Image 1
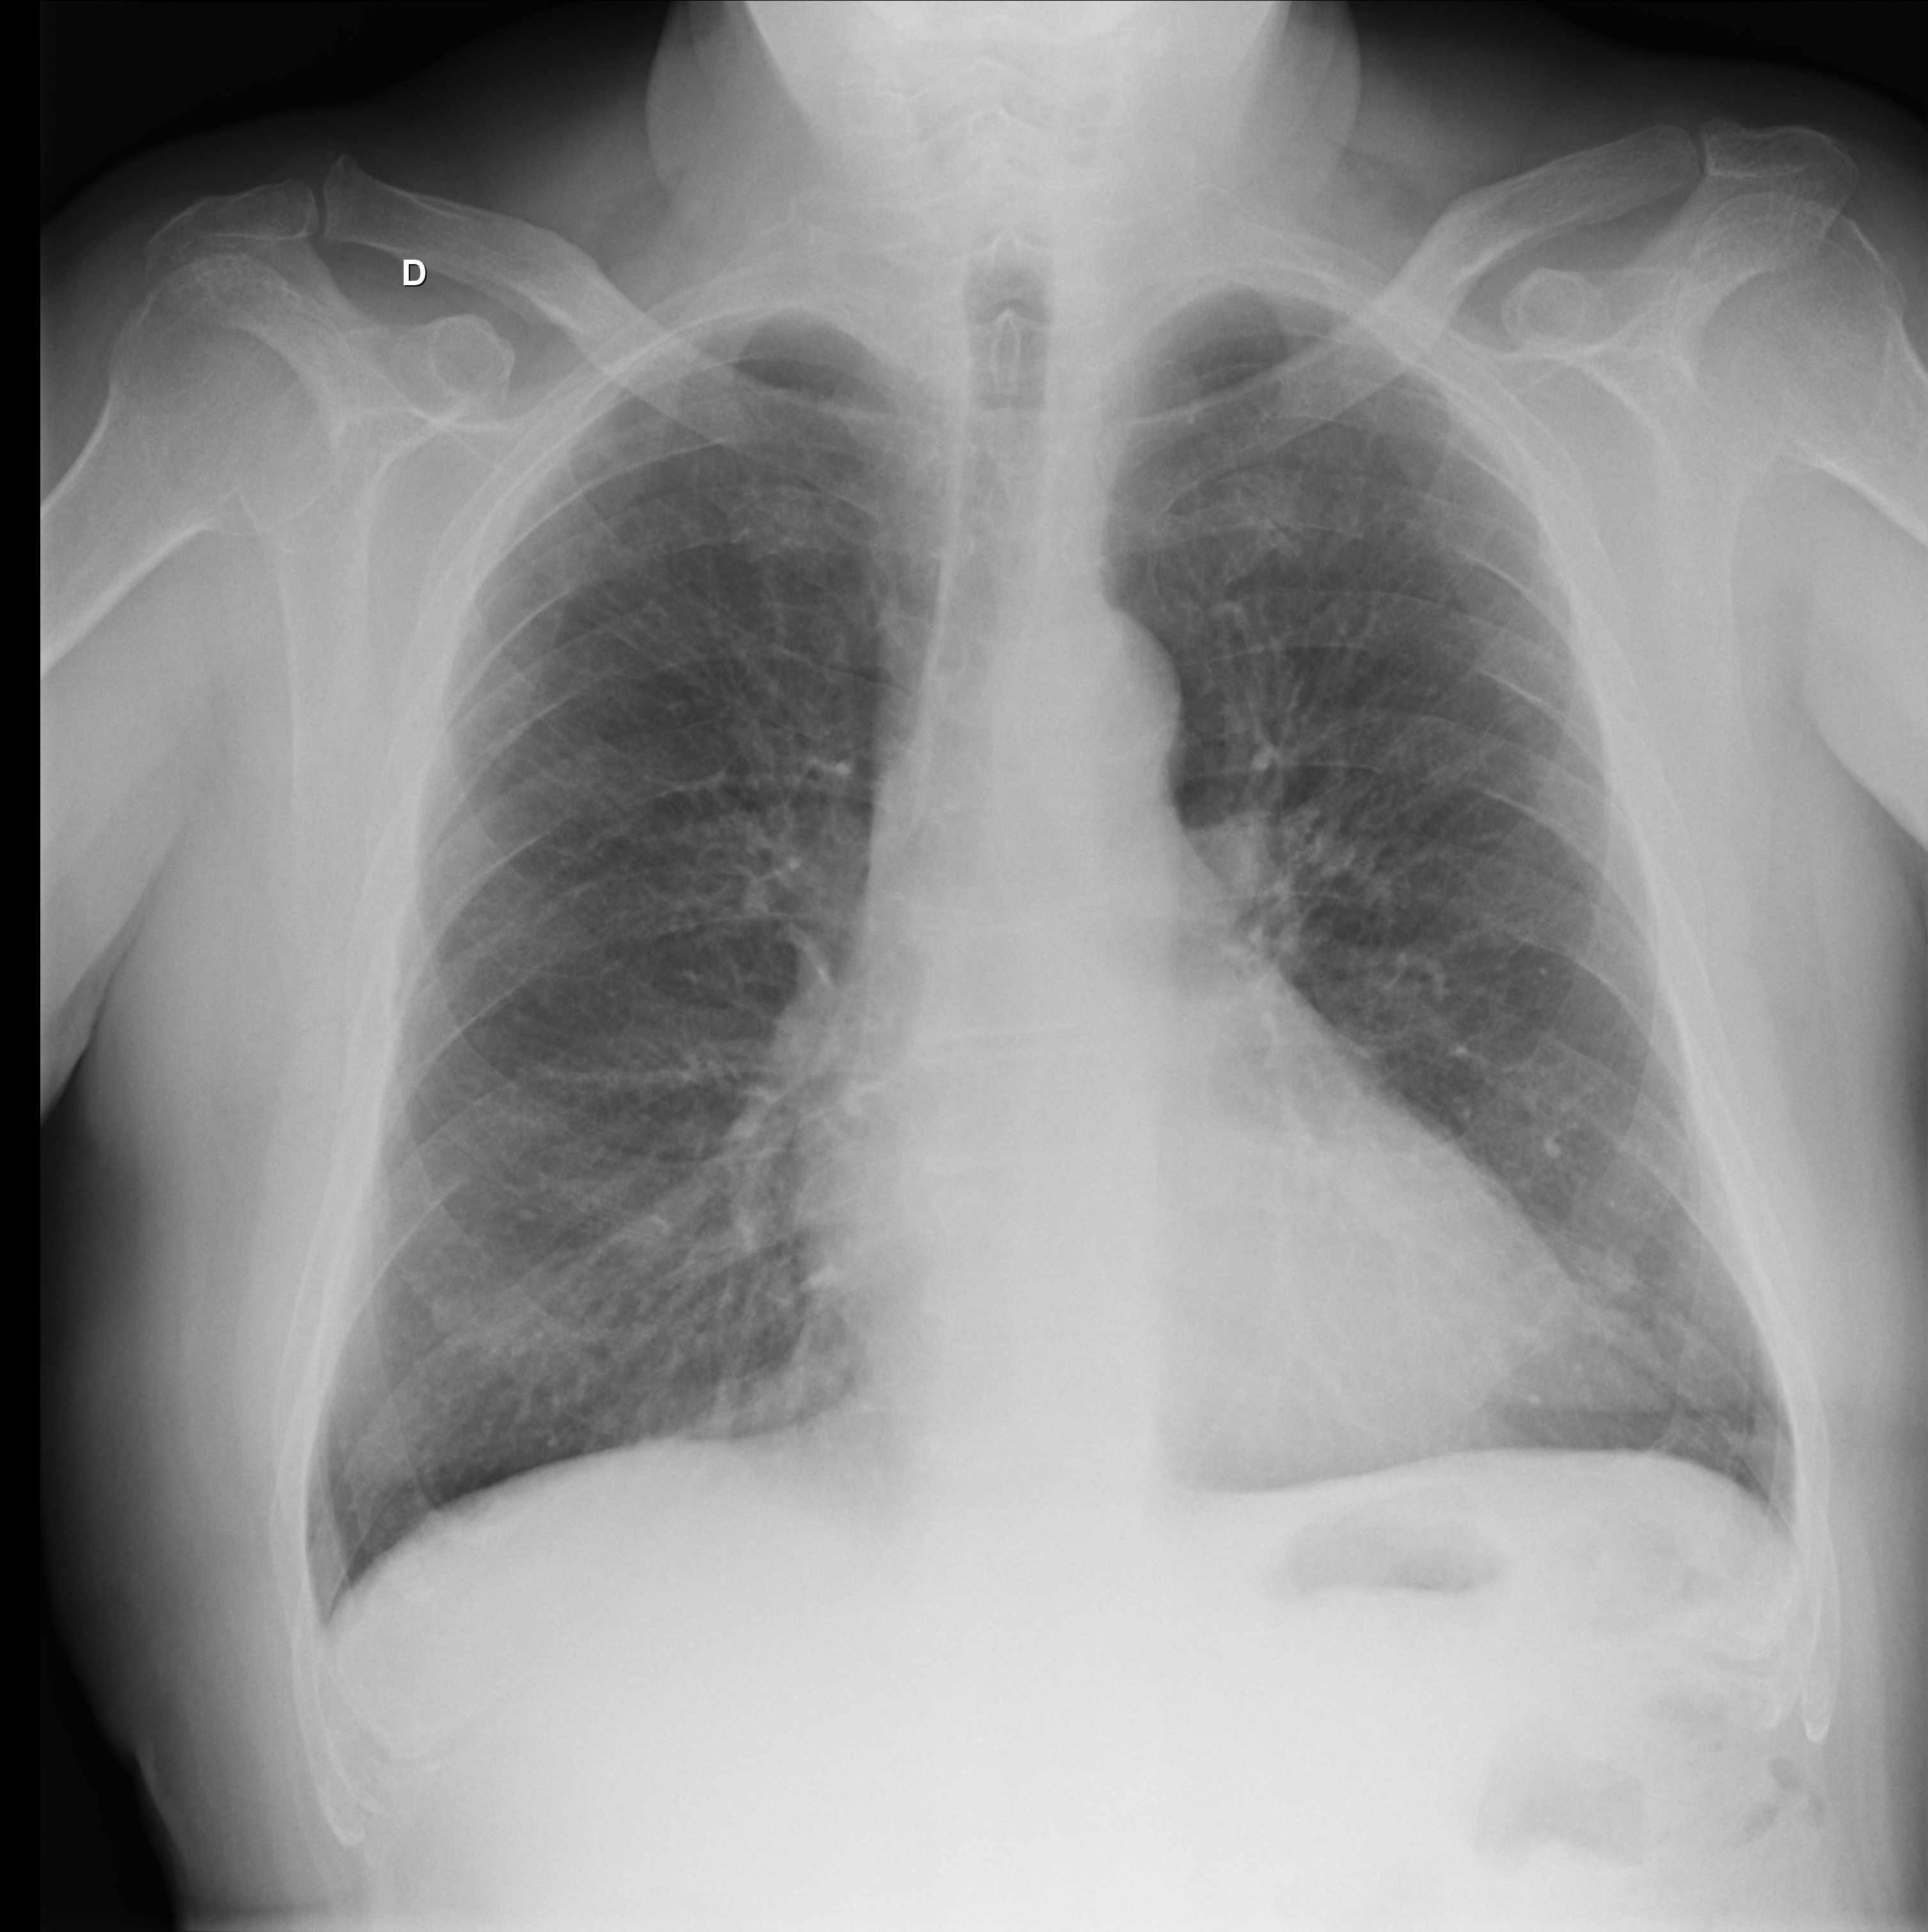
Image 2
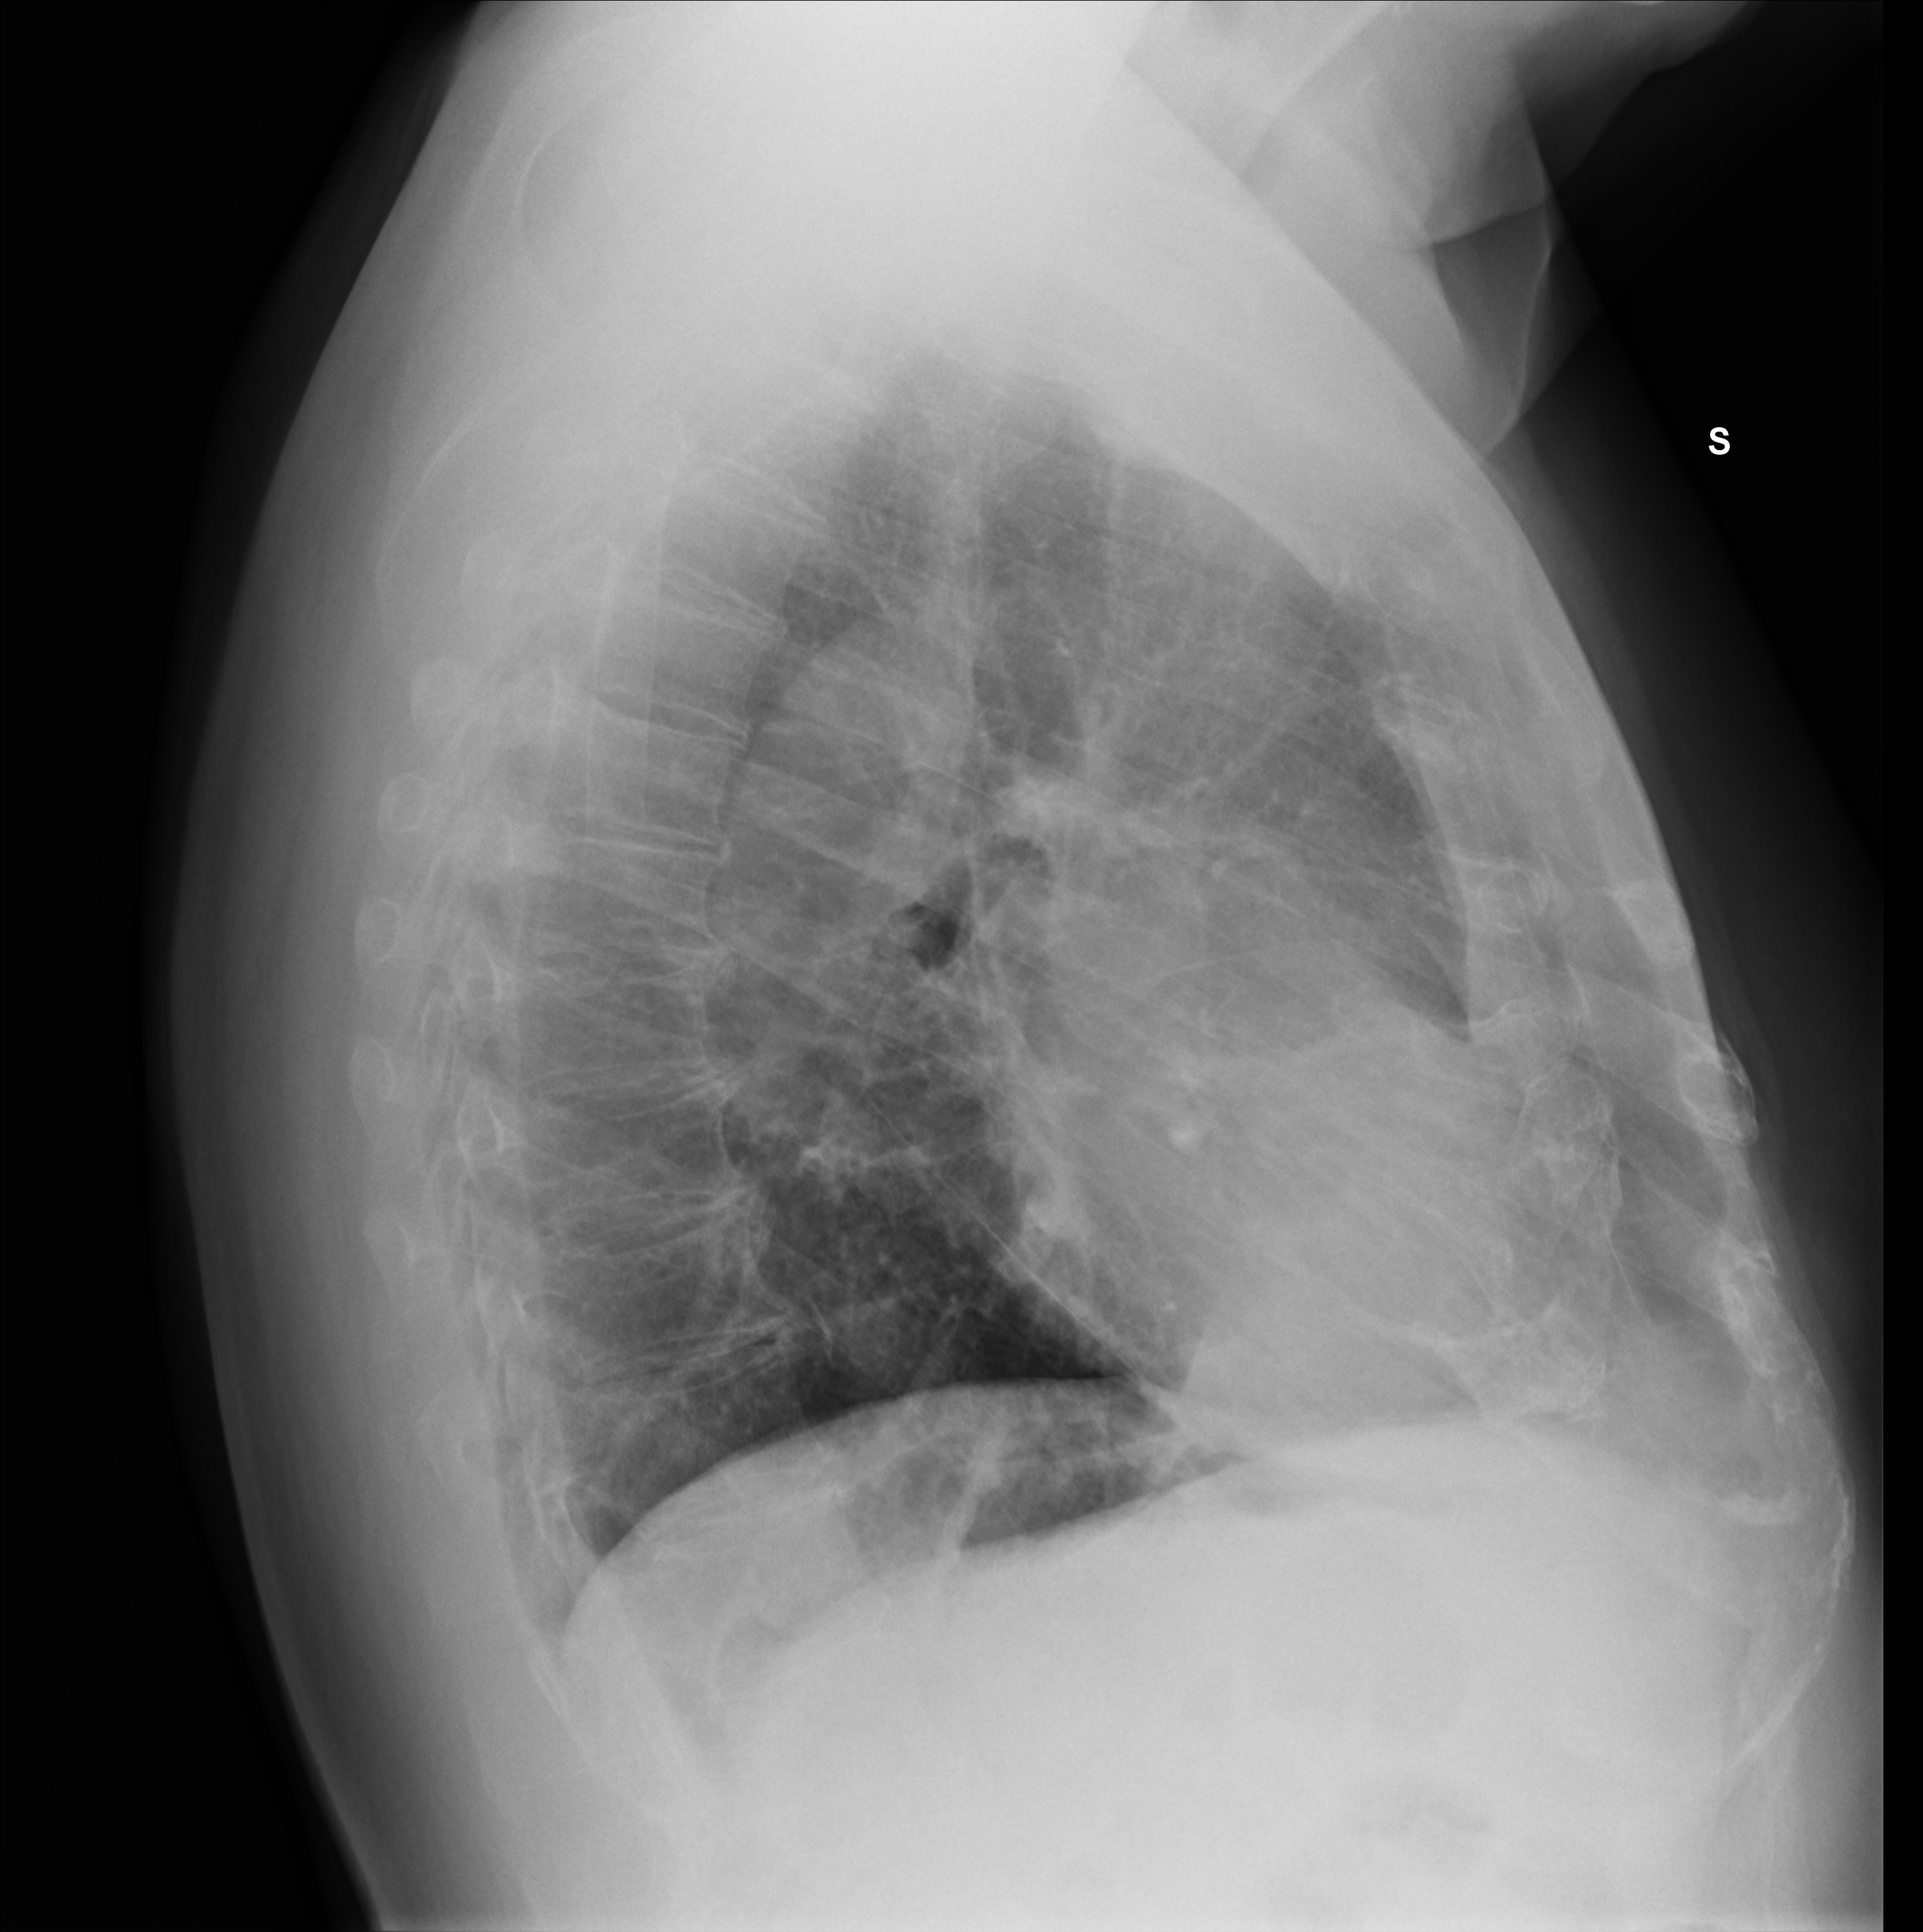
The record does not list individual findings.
Examination: chest radiograph
Projection: PA (Image 1), lateral (Image 2)
COVID-19 swab: negative
Recorded assessment: no apparent lung finding recorded